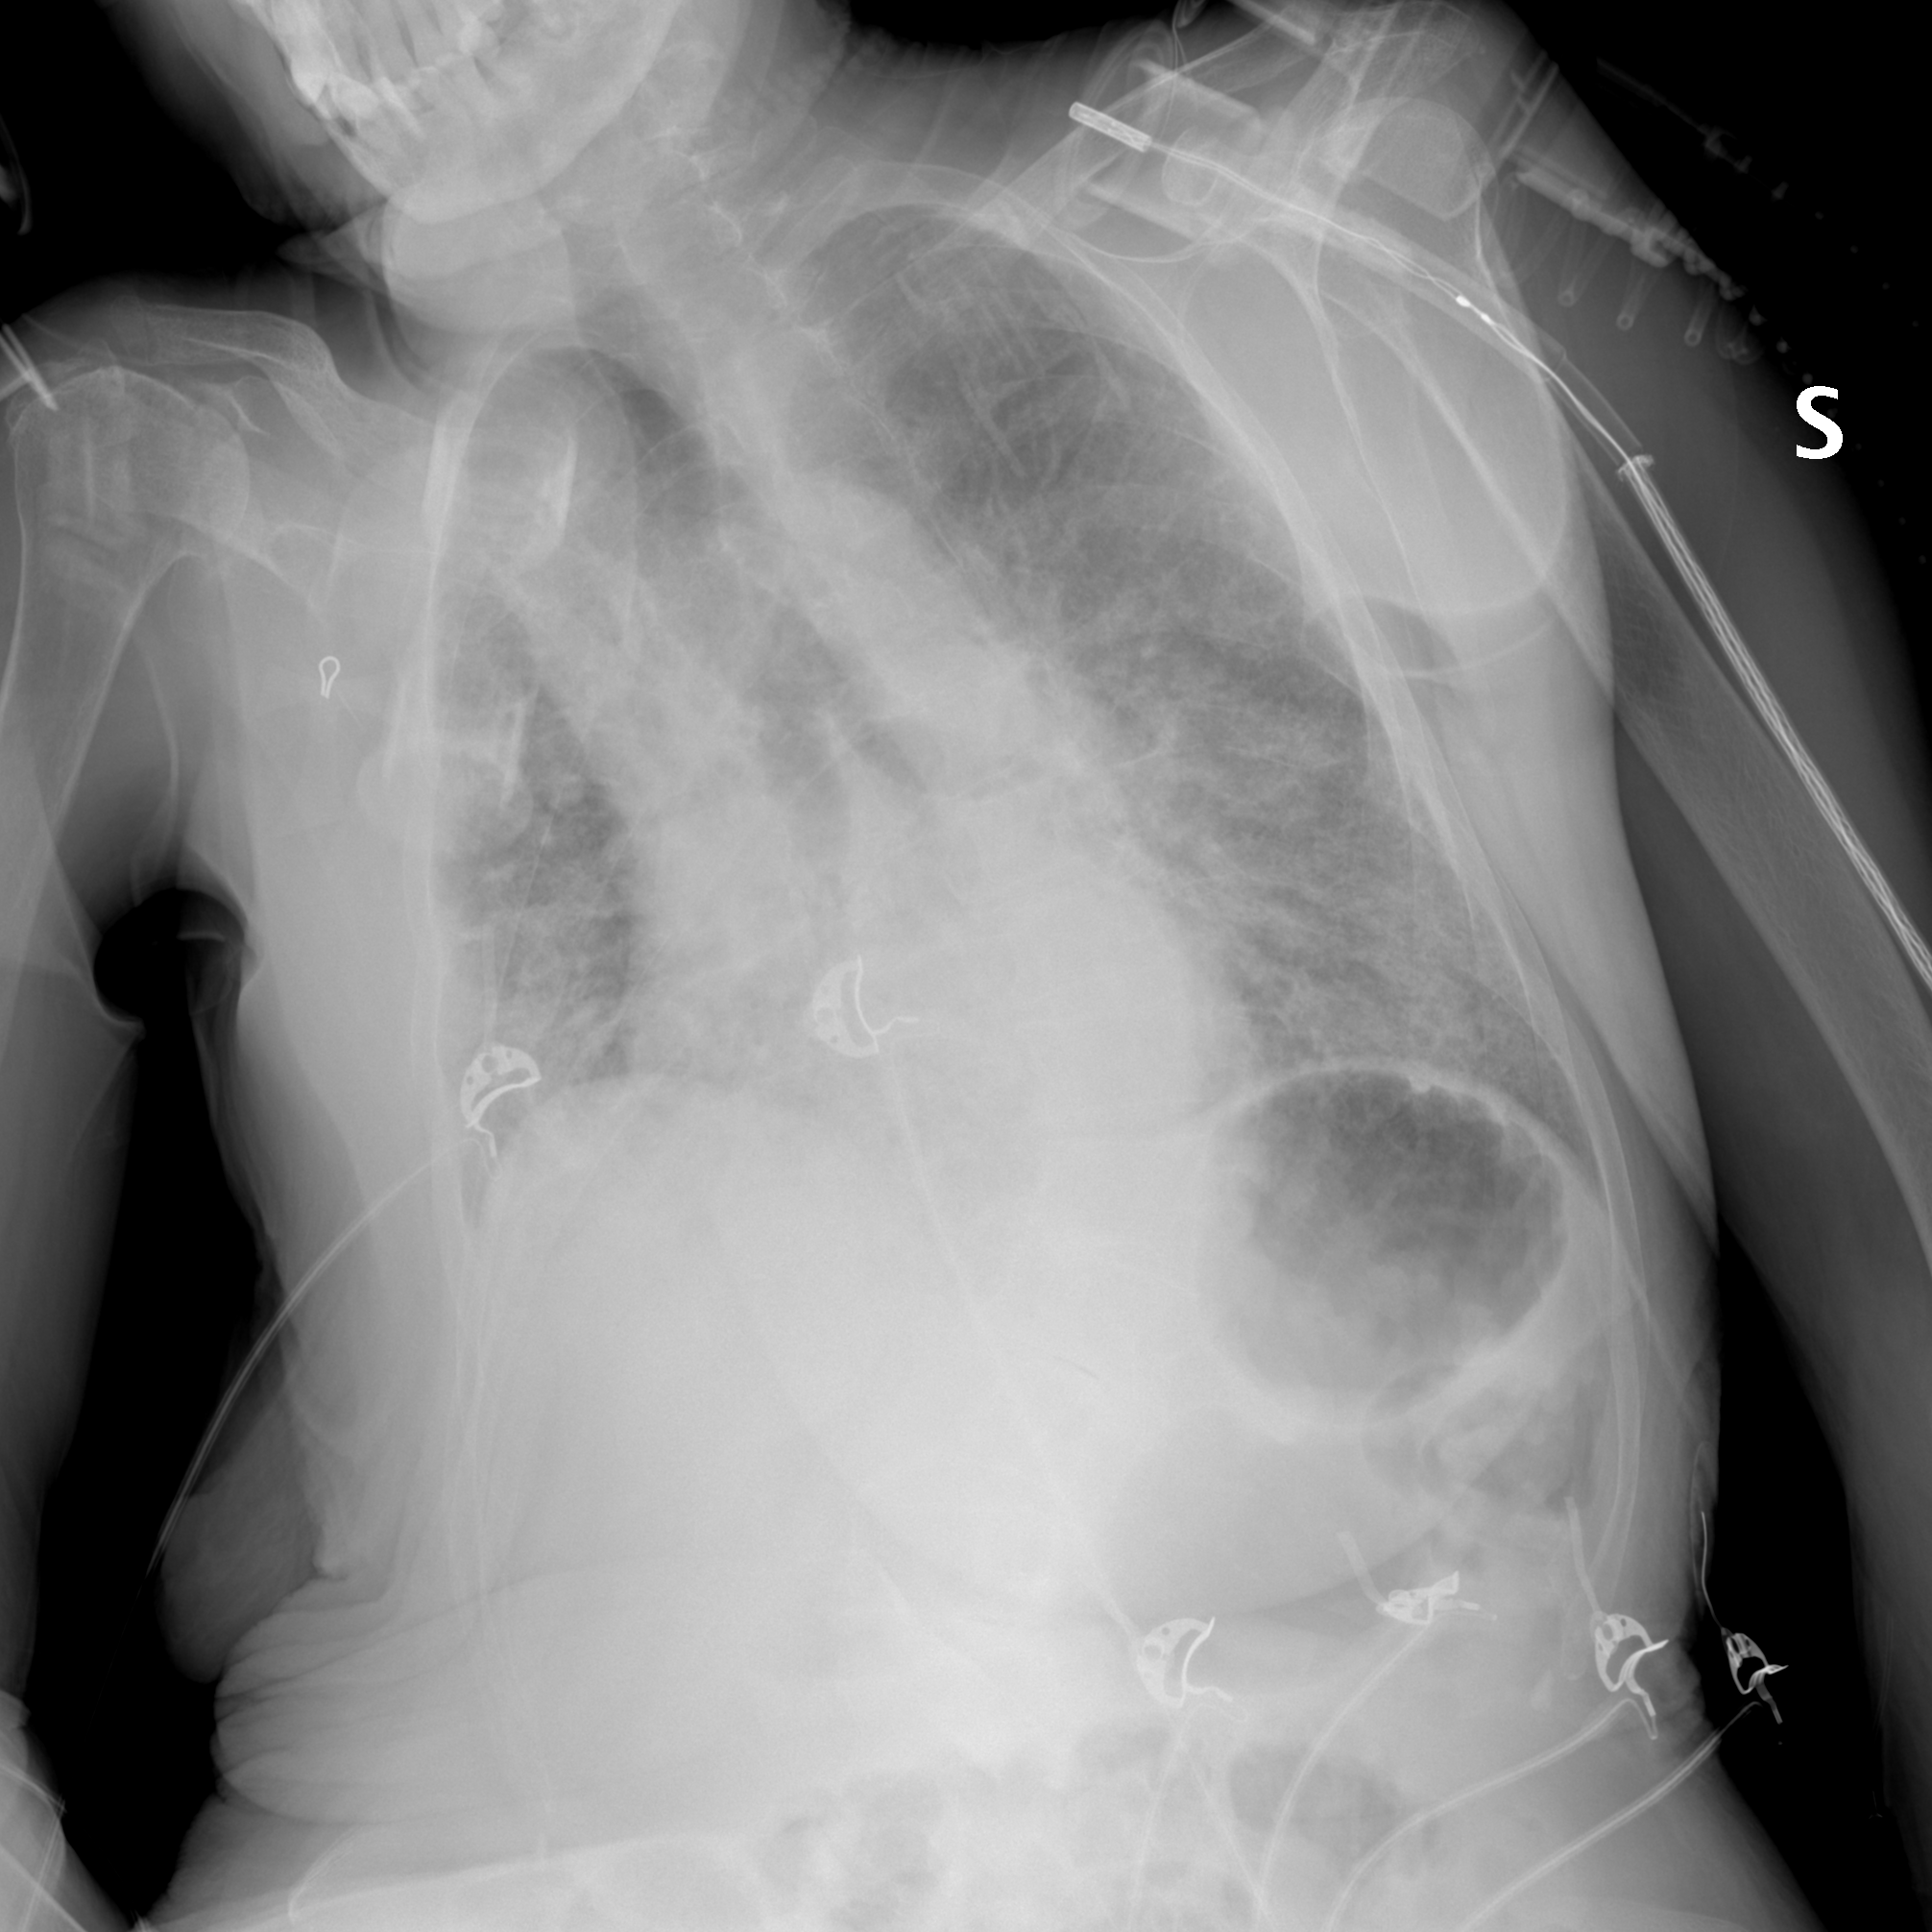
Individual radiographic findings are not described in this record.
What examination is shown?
This is a chest radiograph in the anteroposterior (AP) projection.
Laboratory testing of a nasopharyngeal swab was positive for SARS-CoV-2.